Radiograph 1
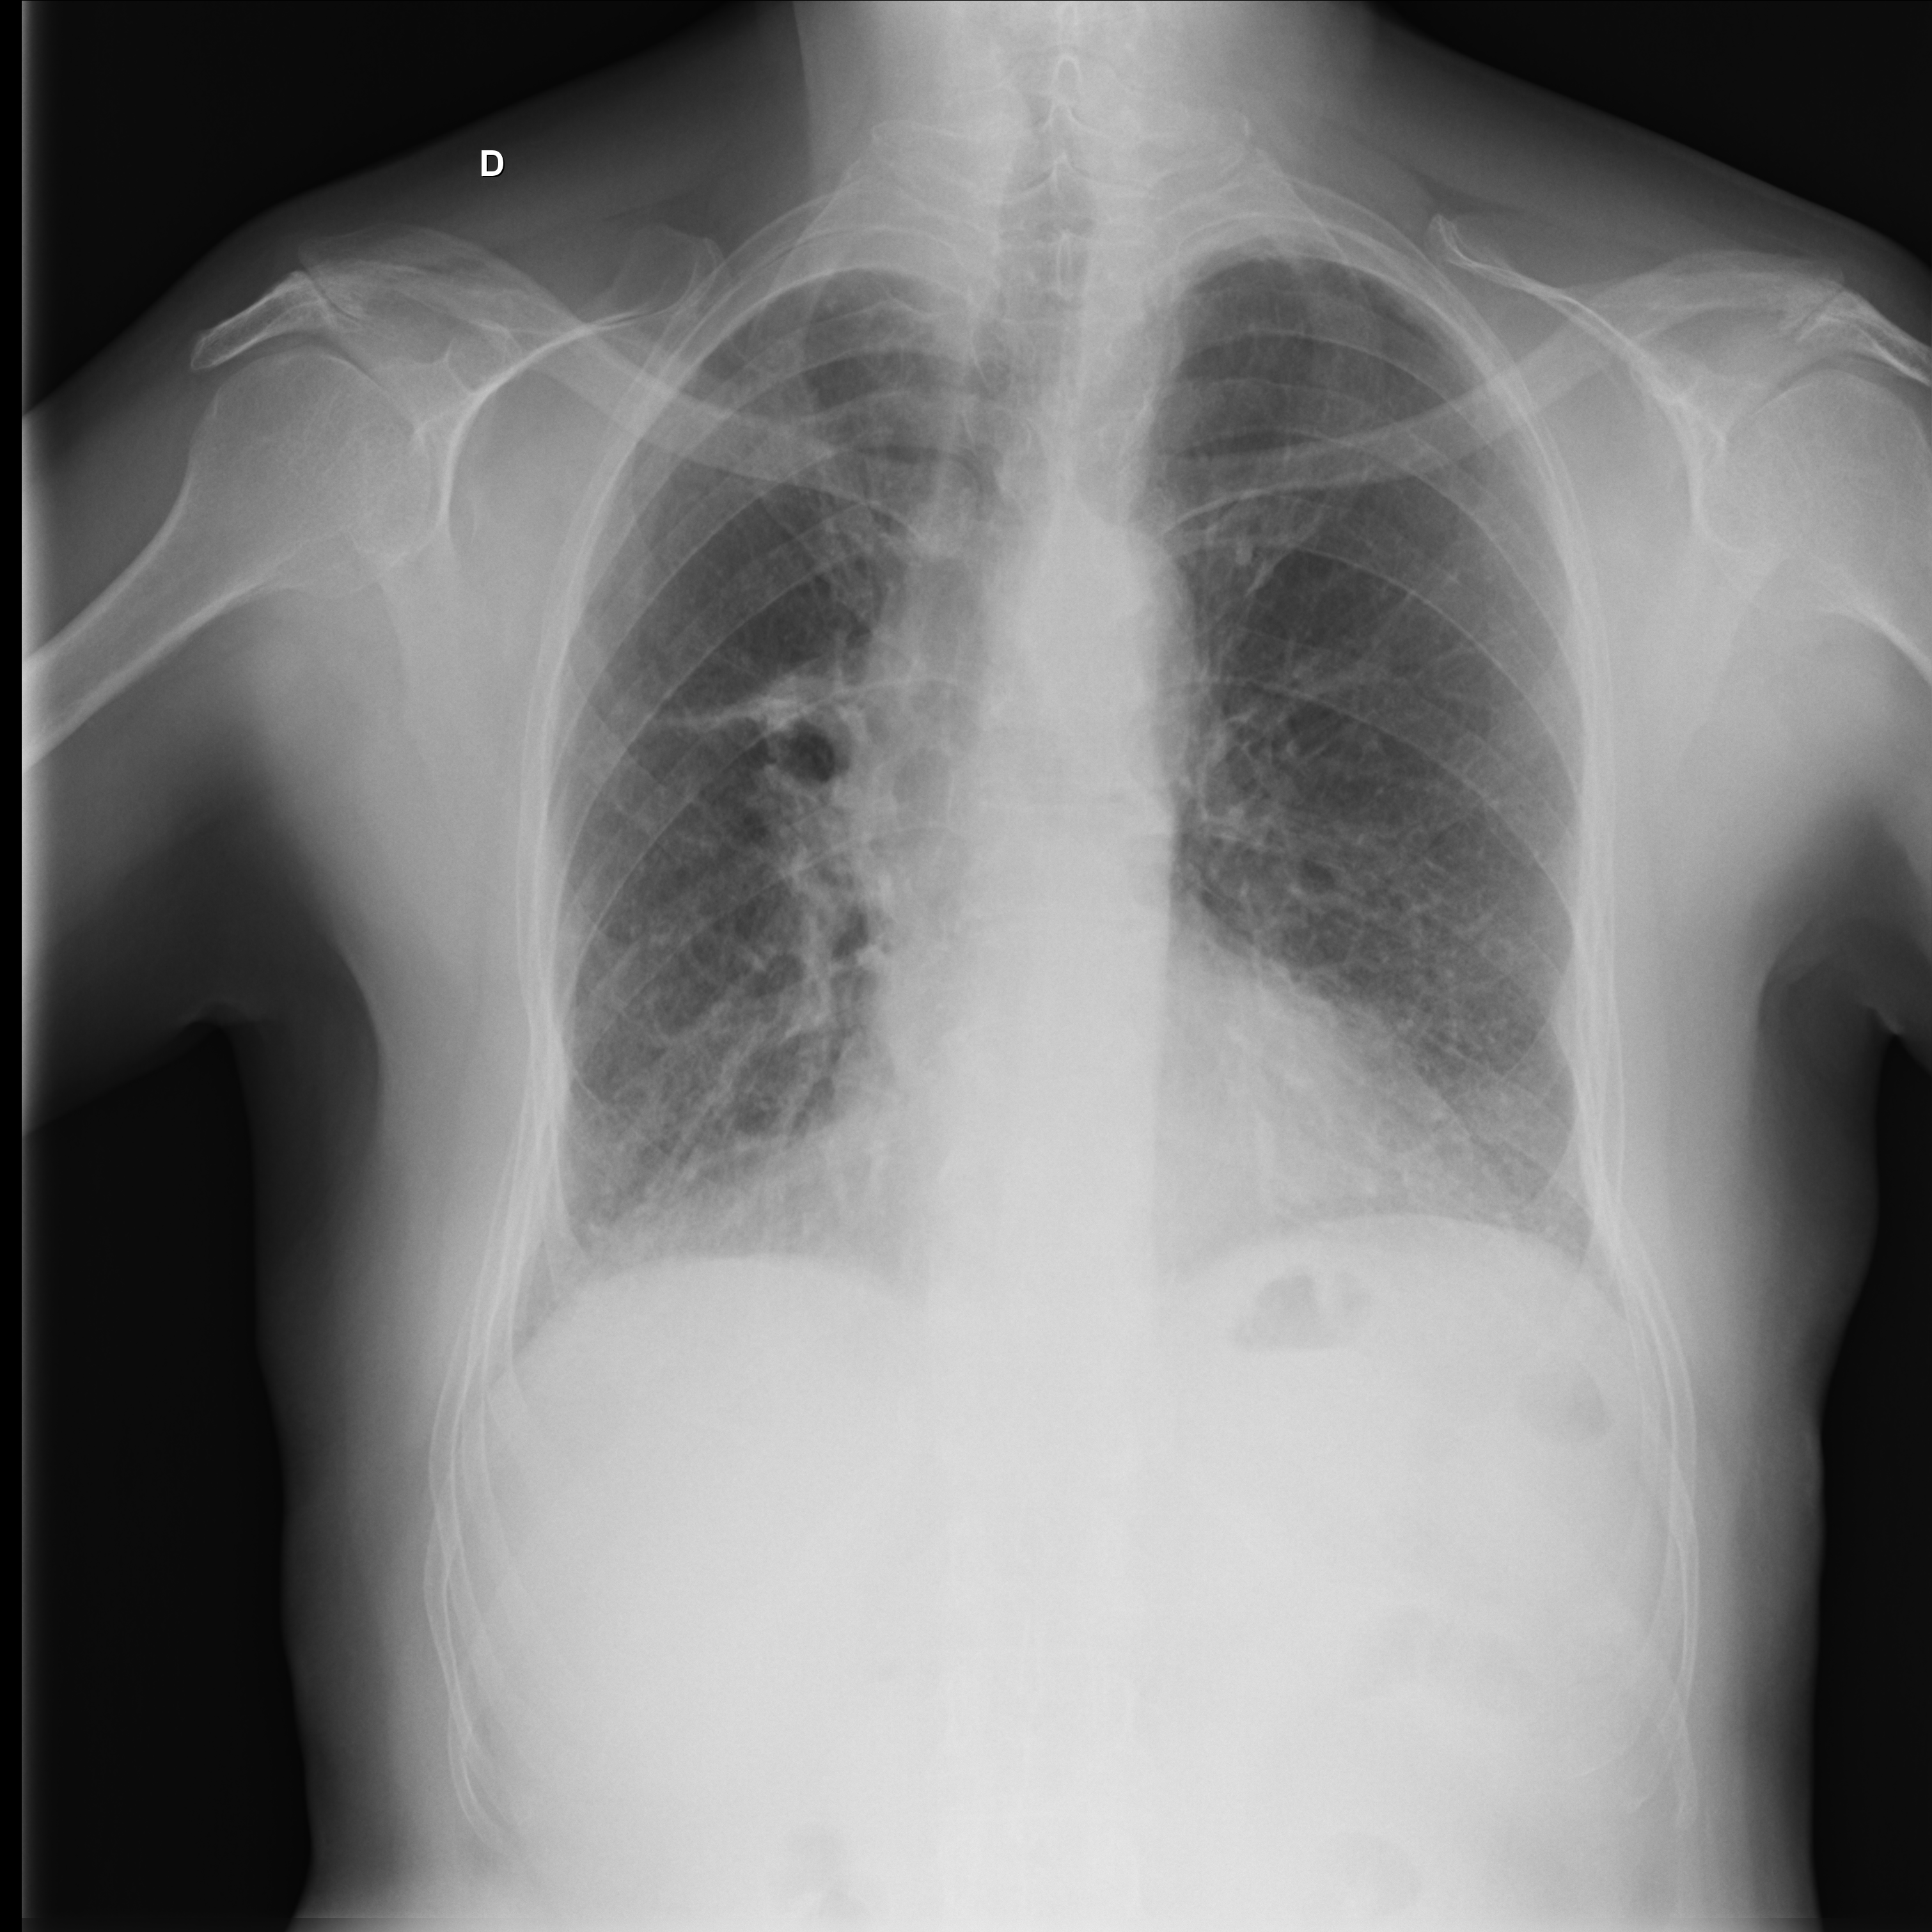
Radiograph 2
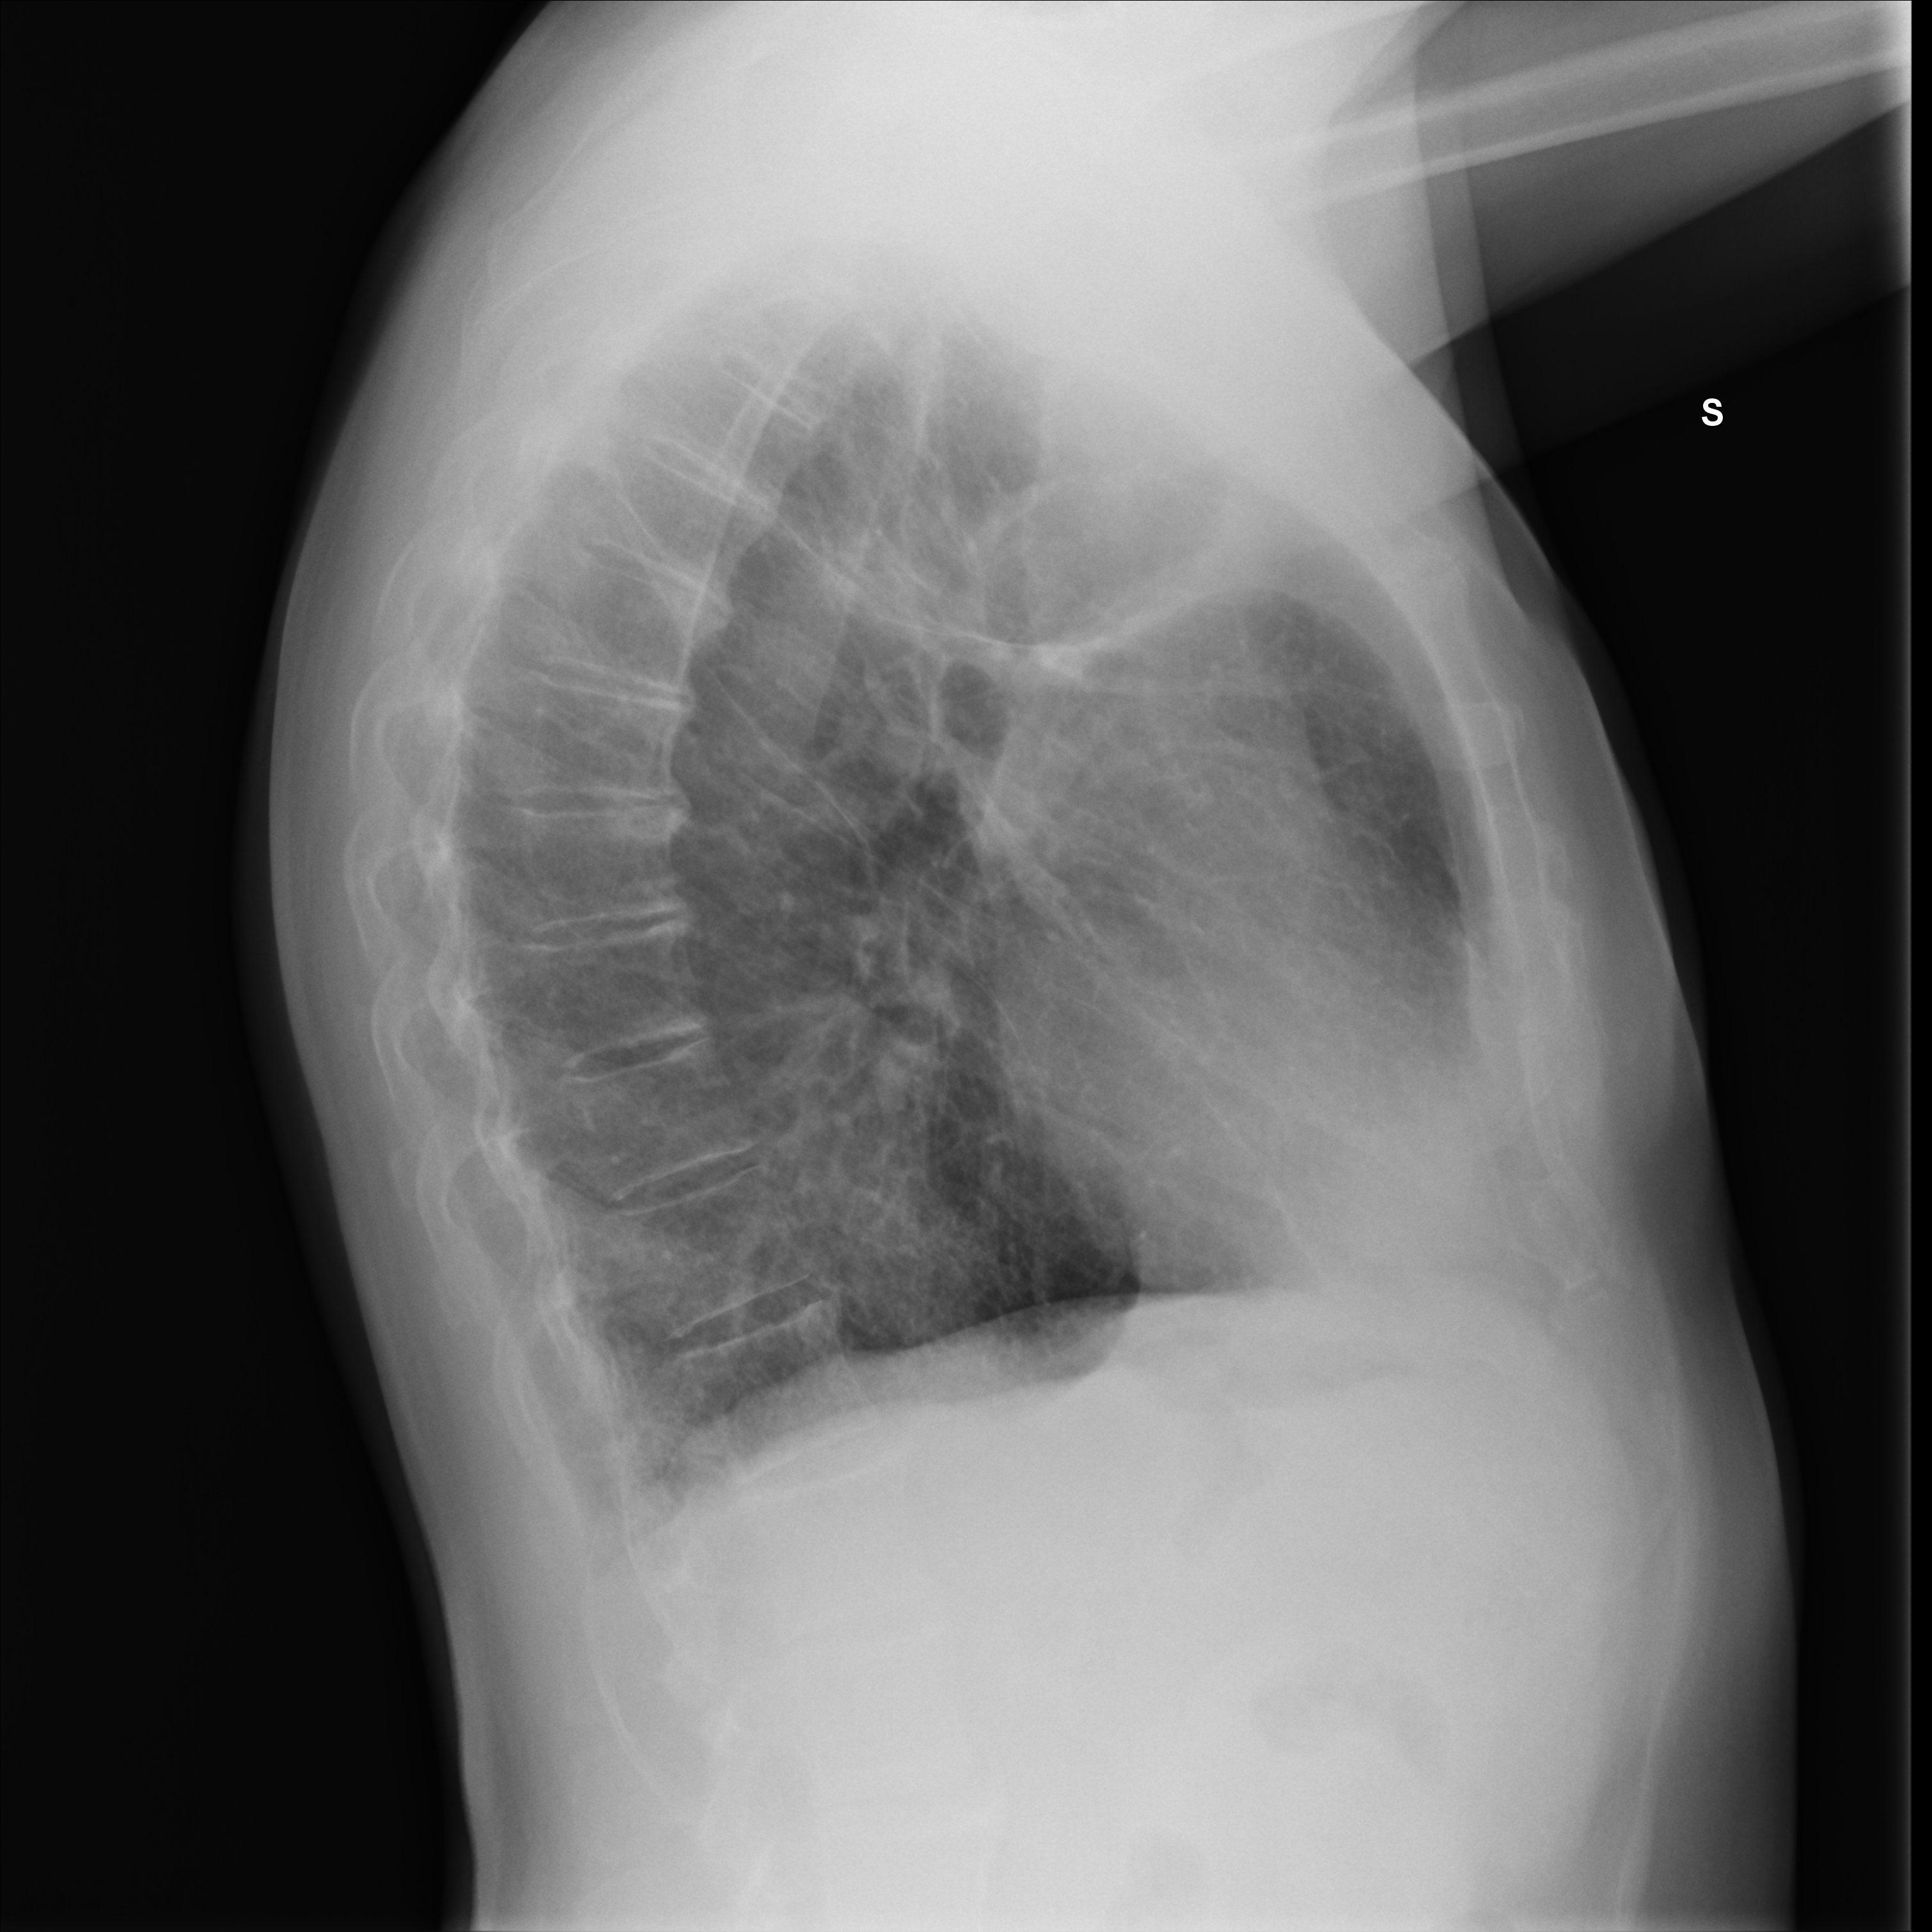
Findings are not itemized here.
Two chest films of the same patient: PA (Radiograph 1), lateral (Radiograph 2).
LABORATORY (SARS-CoV-2, nasopharyngeal swab):
Negative.
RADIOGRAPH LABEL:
Abnormal finding present.